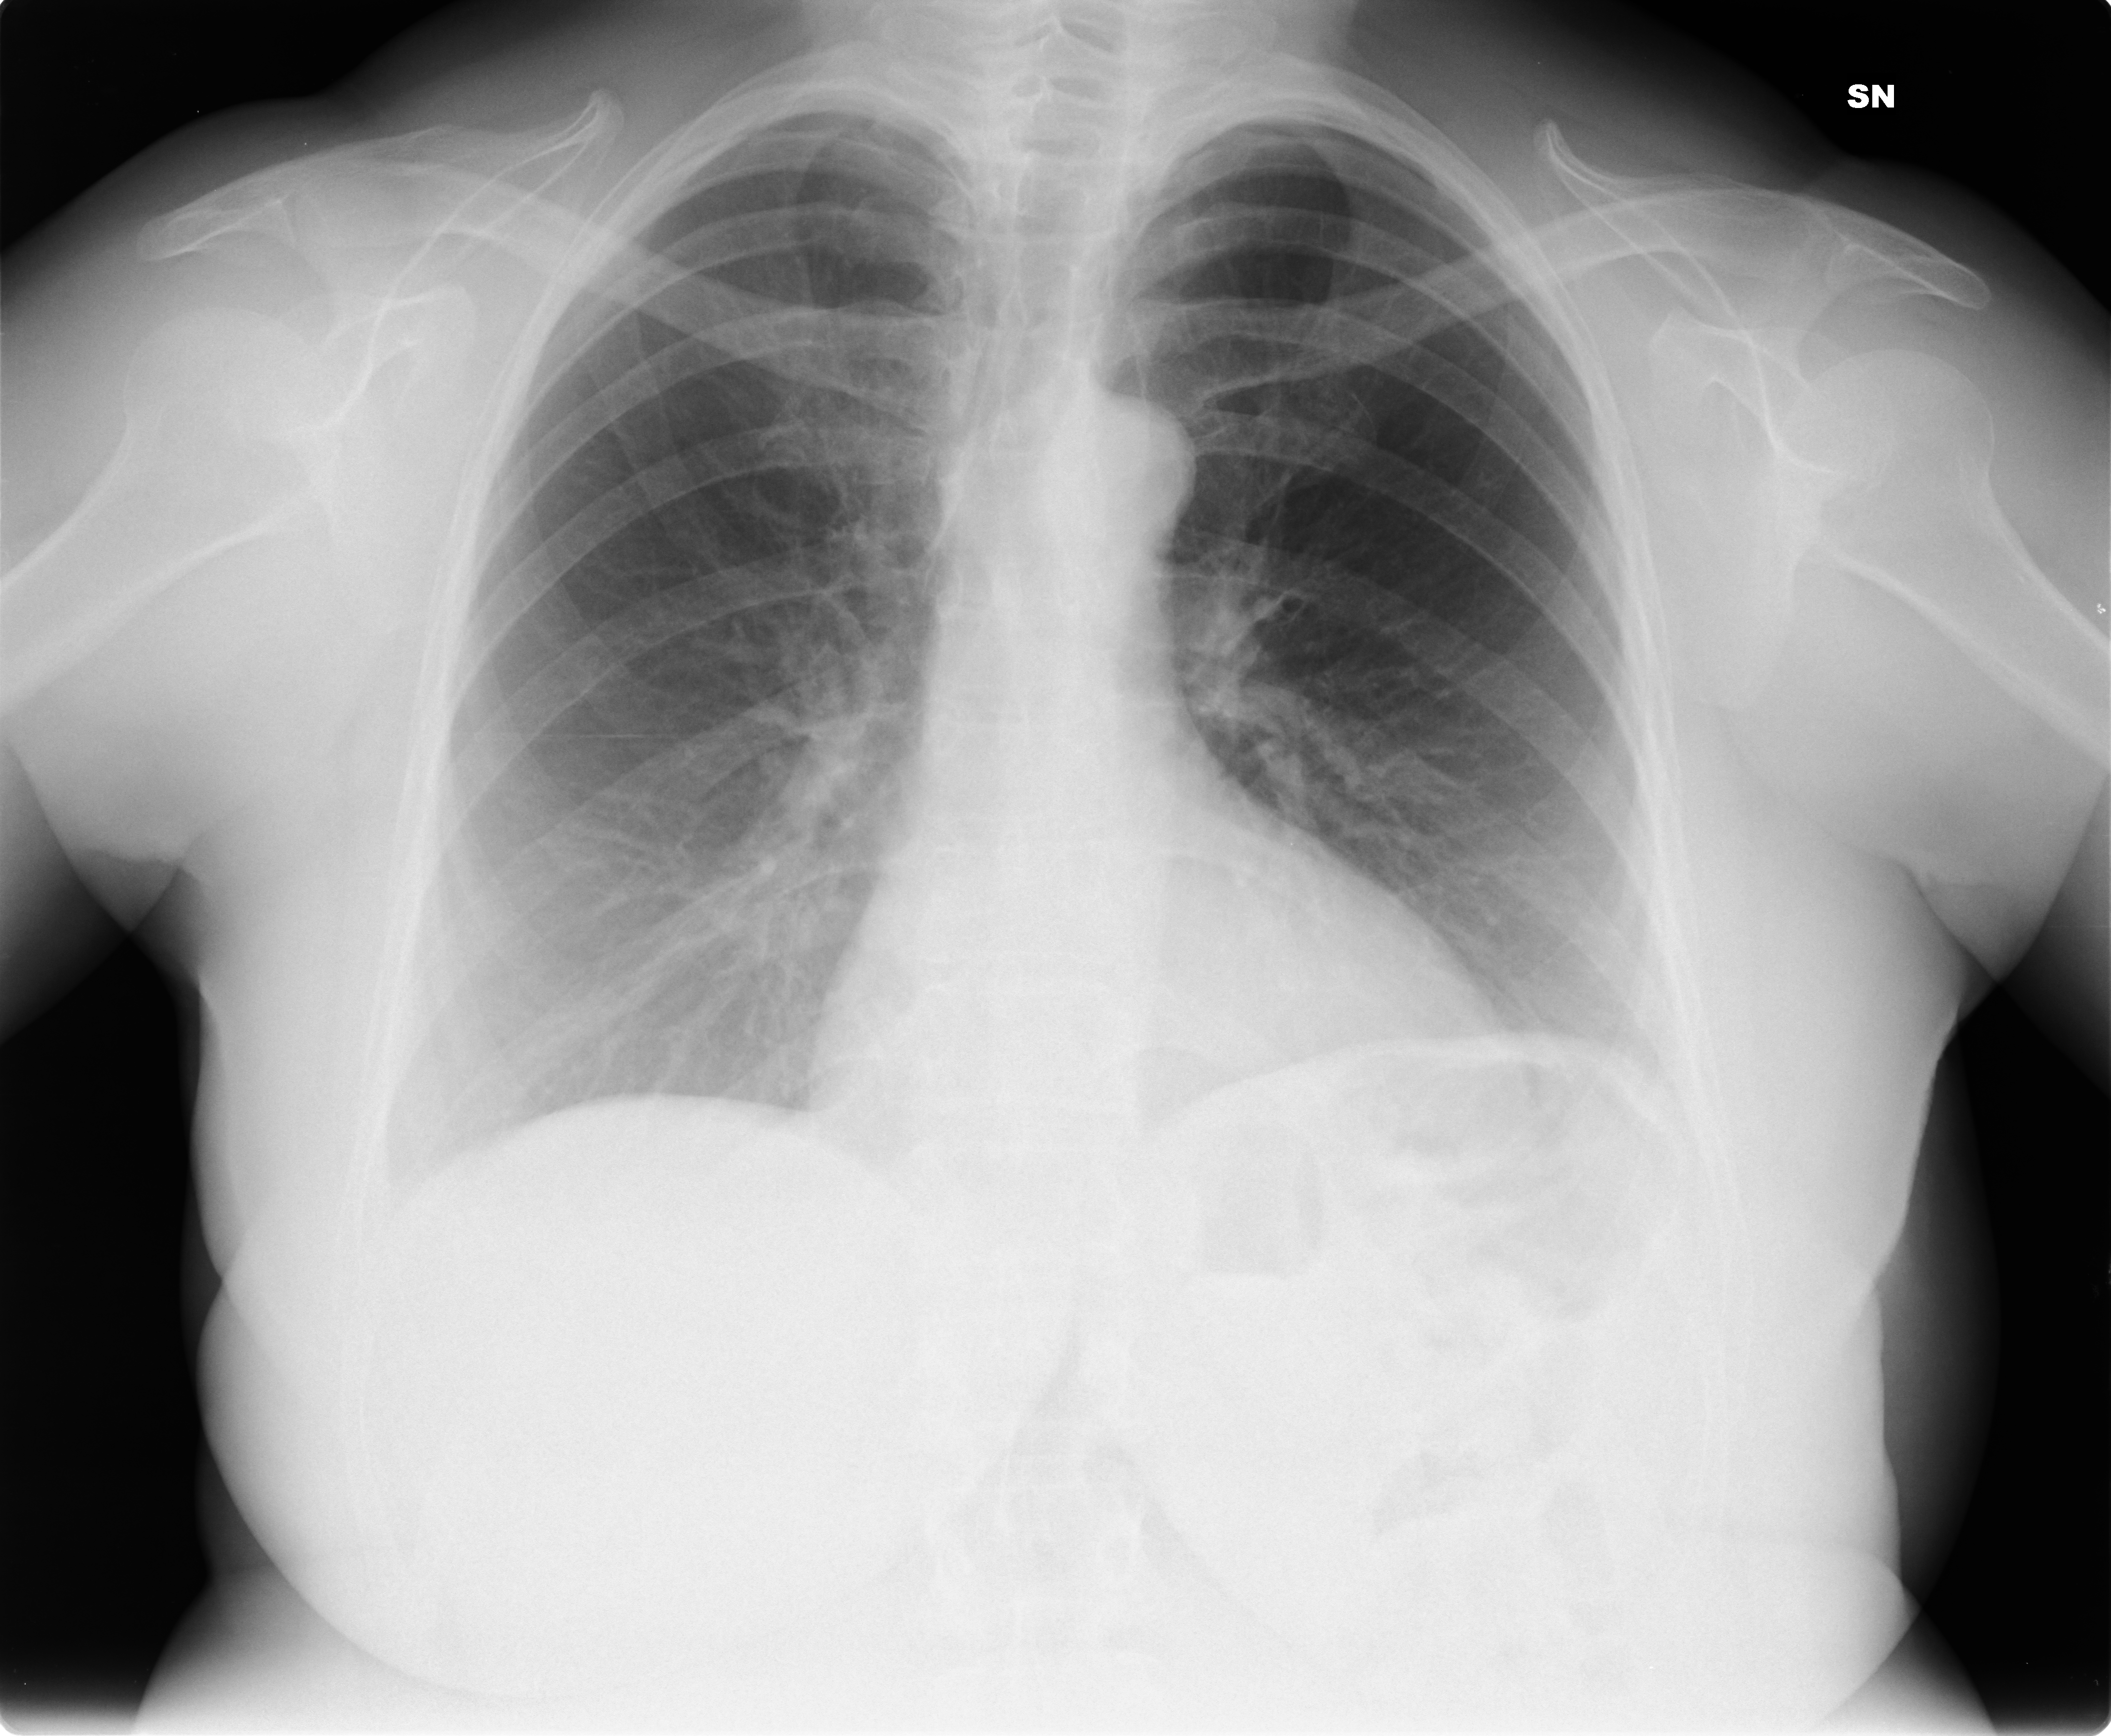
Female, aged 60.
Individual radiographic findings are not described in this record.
Chest X-ray.
The patient's COVID-19 swab test came back negative.
The radiologists saw no apparent lung abnormality.